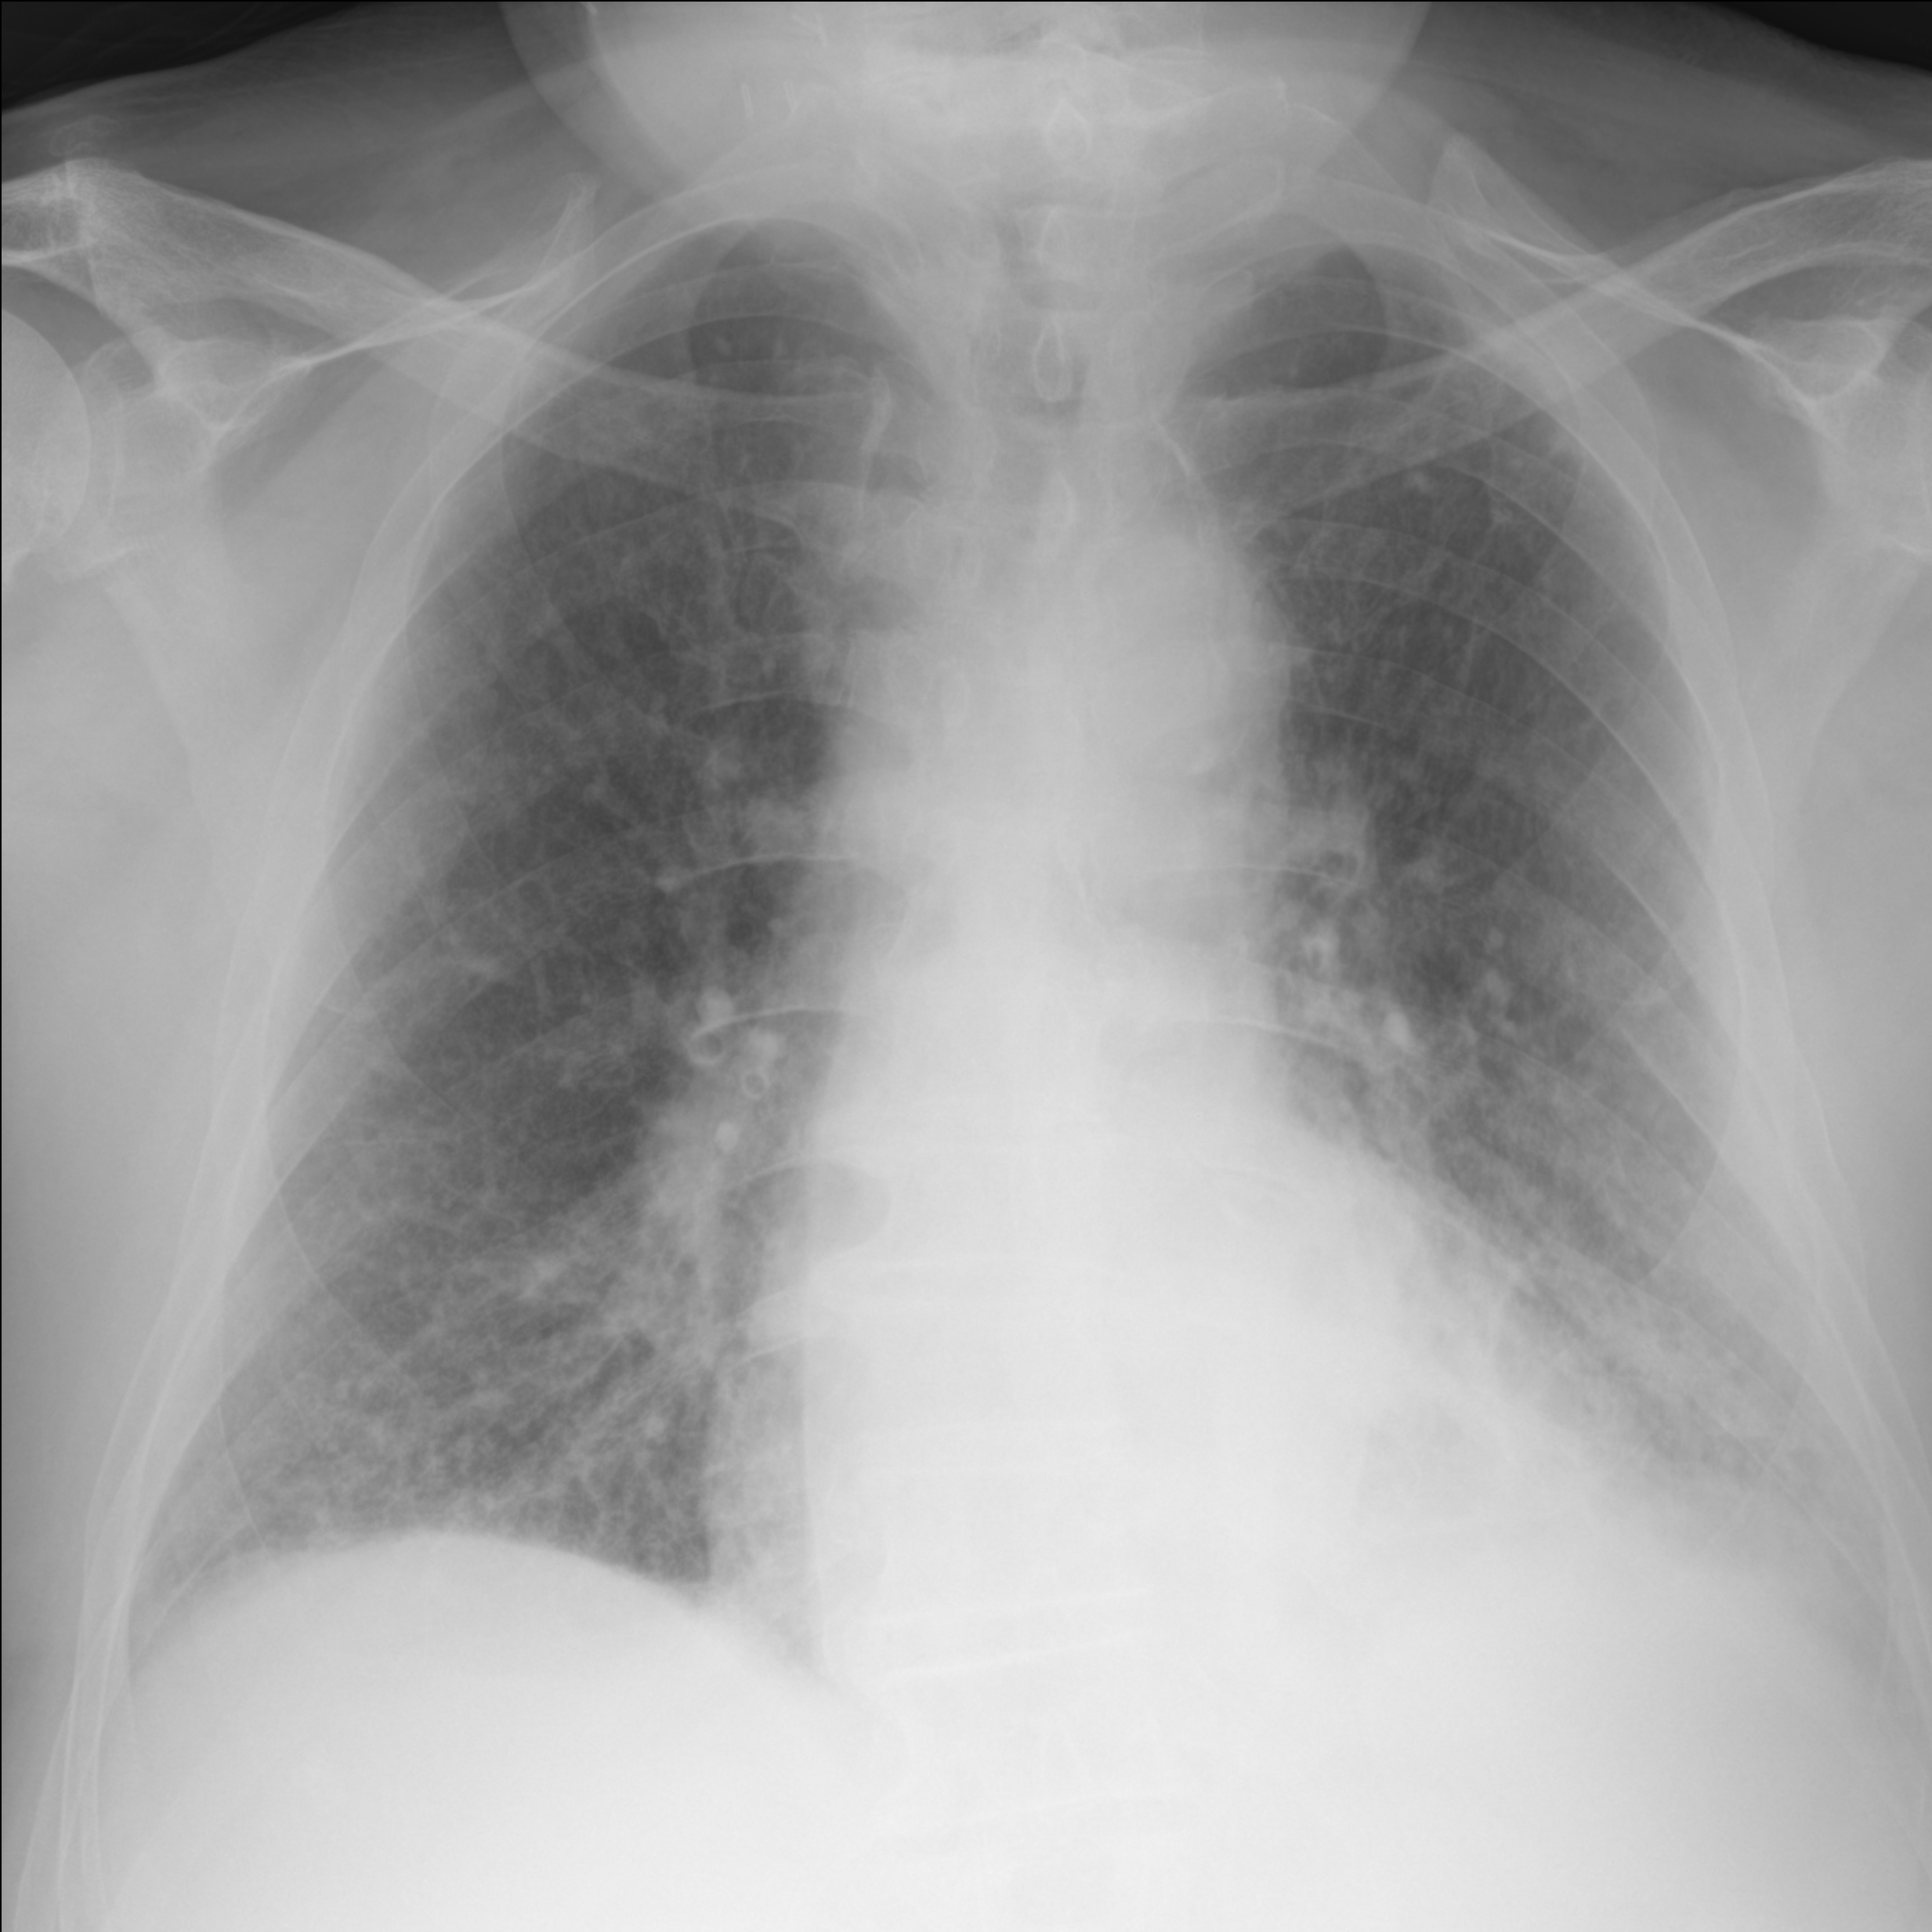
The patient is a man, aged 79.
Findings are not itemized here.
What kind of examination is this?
This is a chest radiograph in the AP (anteroposterior) projection.
A nasopharyngeal swab confirmed SARS-CoV-2 infection in this patient.